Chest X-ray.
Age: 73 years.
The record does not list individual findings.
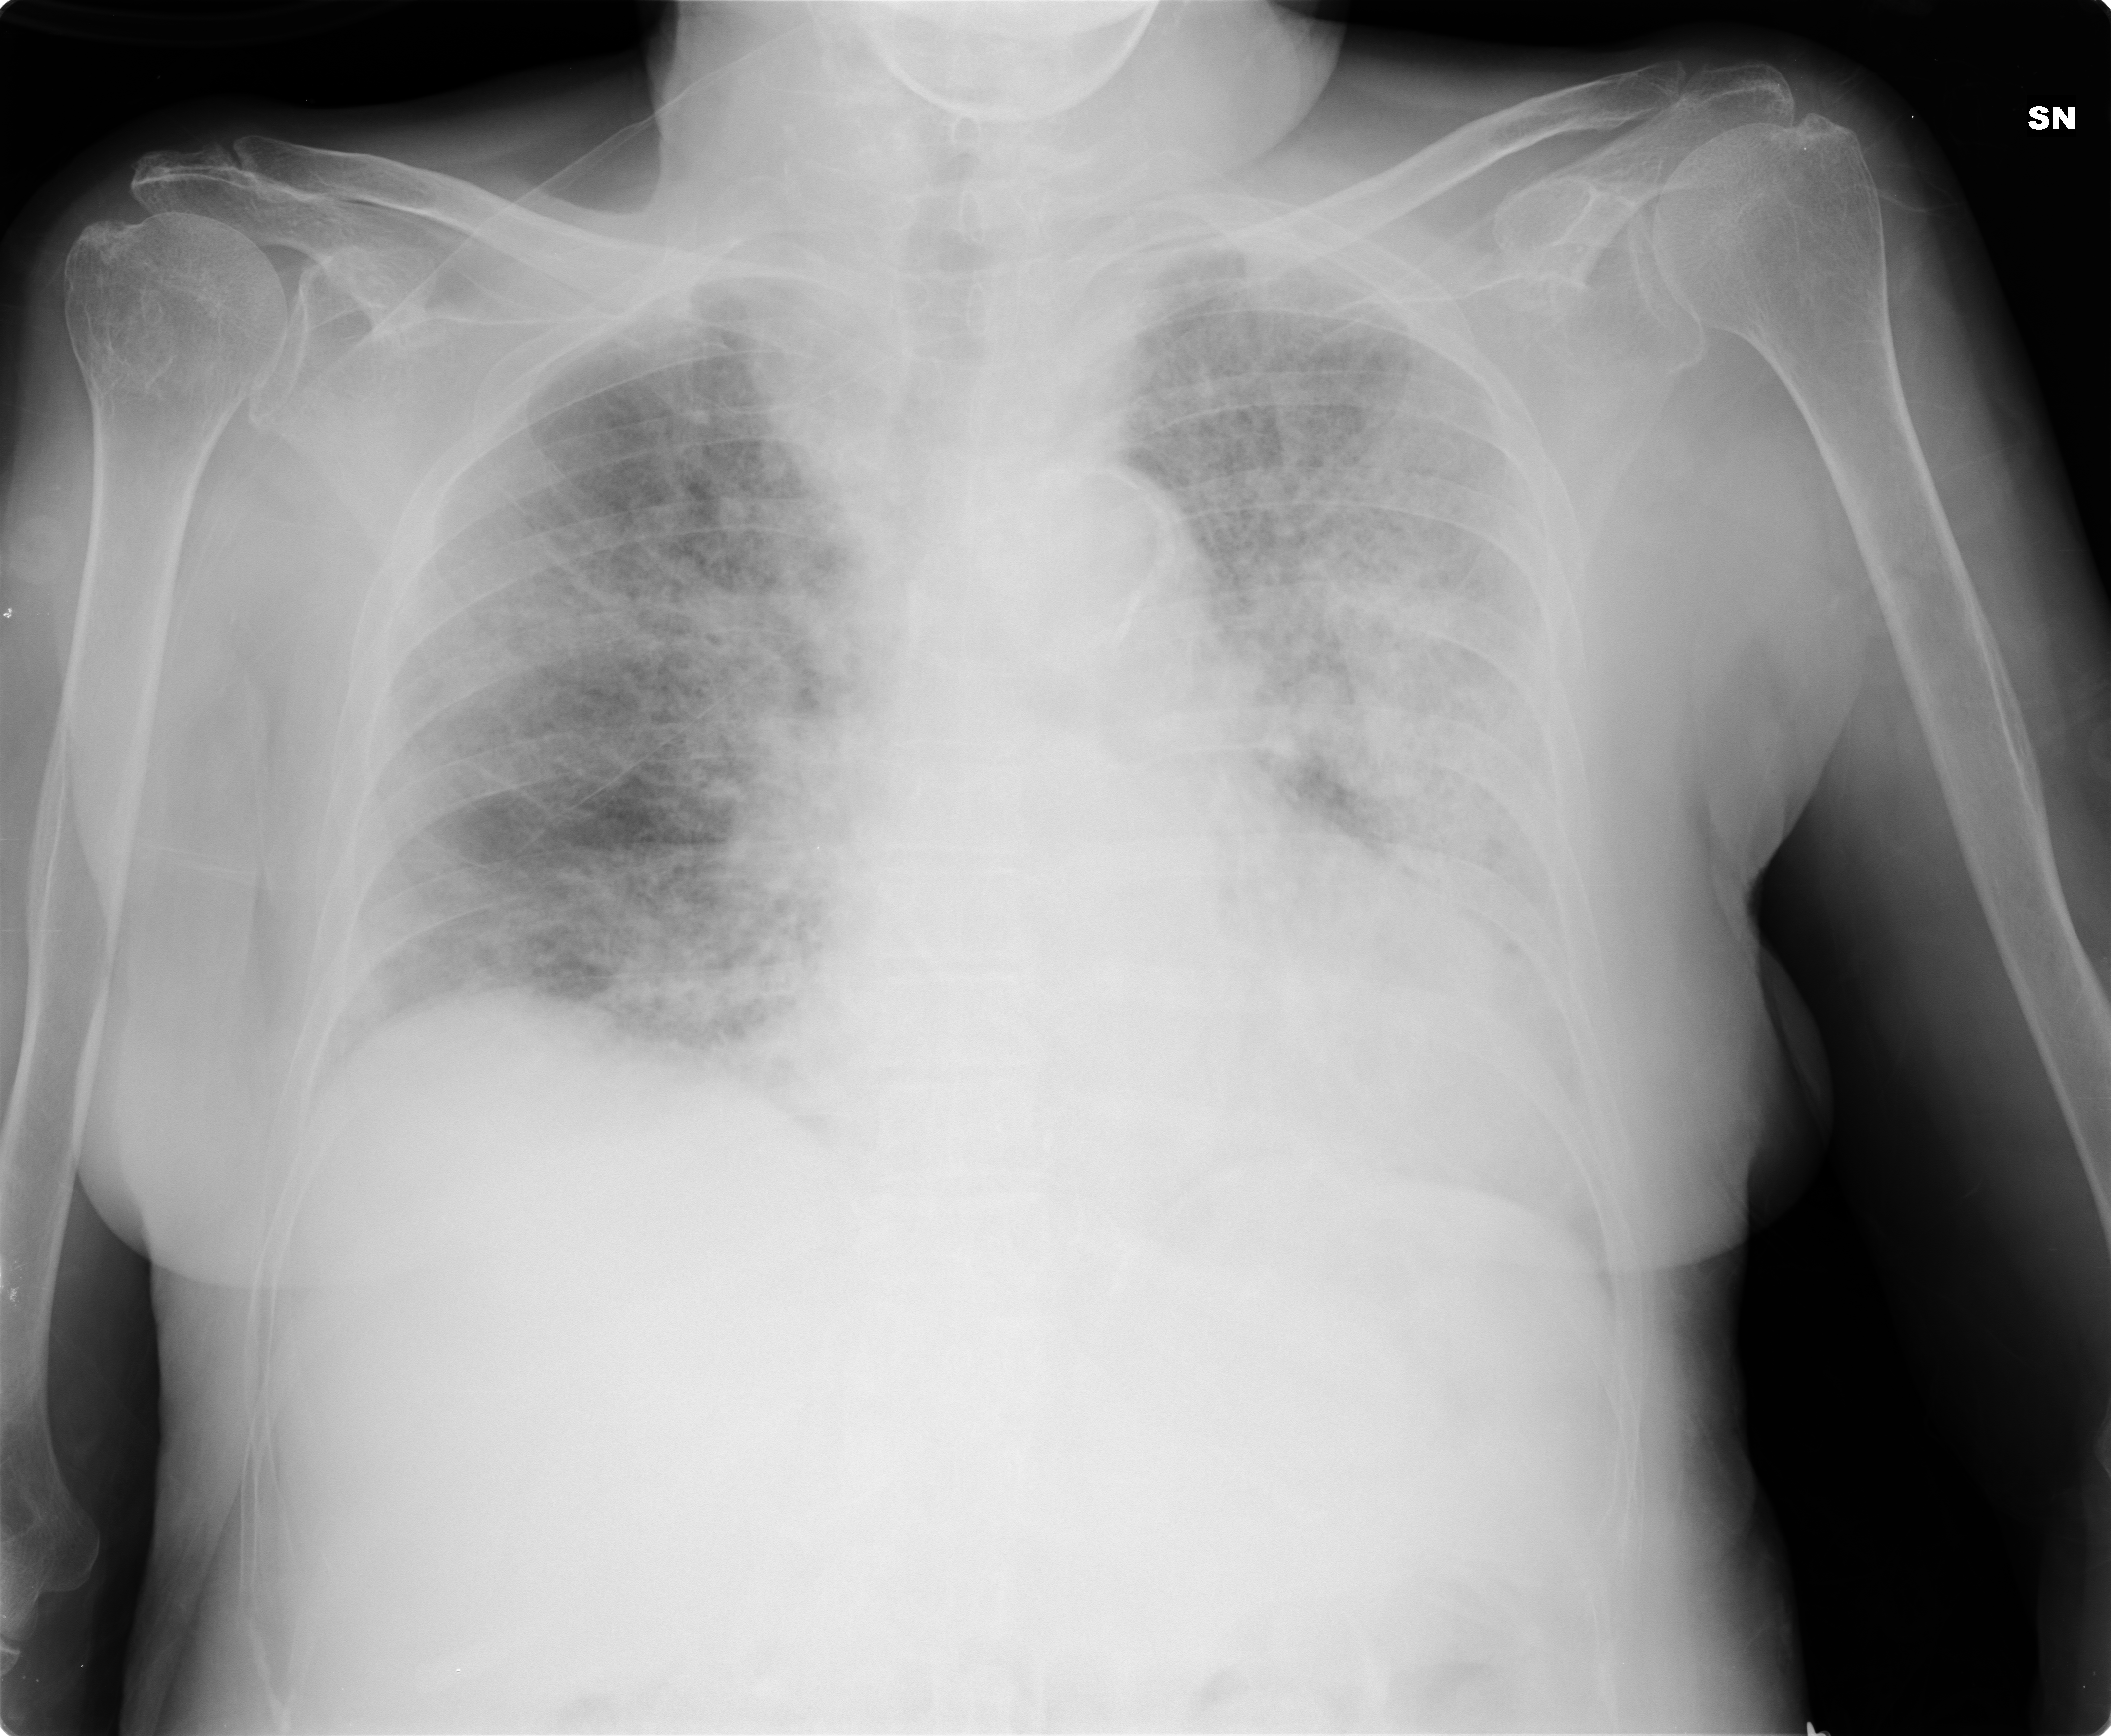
Sex: female
COVID-19 swab: positive
Radiologist review: abnormal (finding recorded)